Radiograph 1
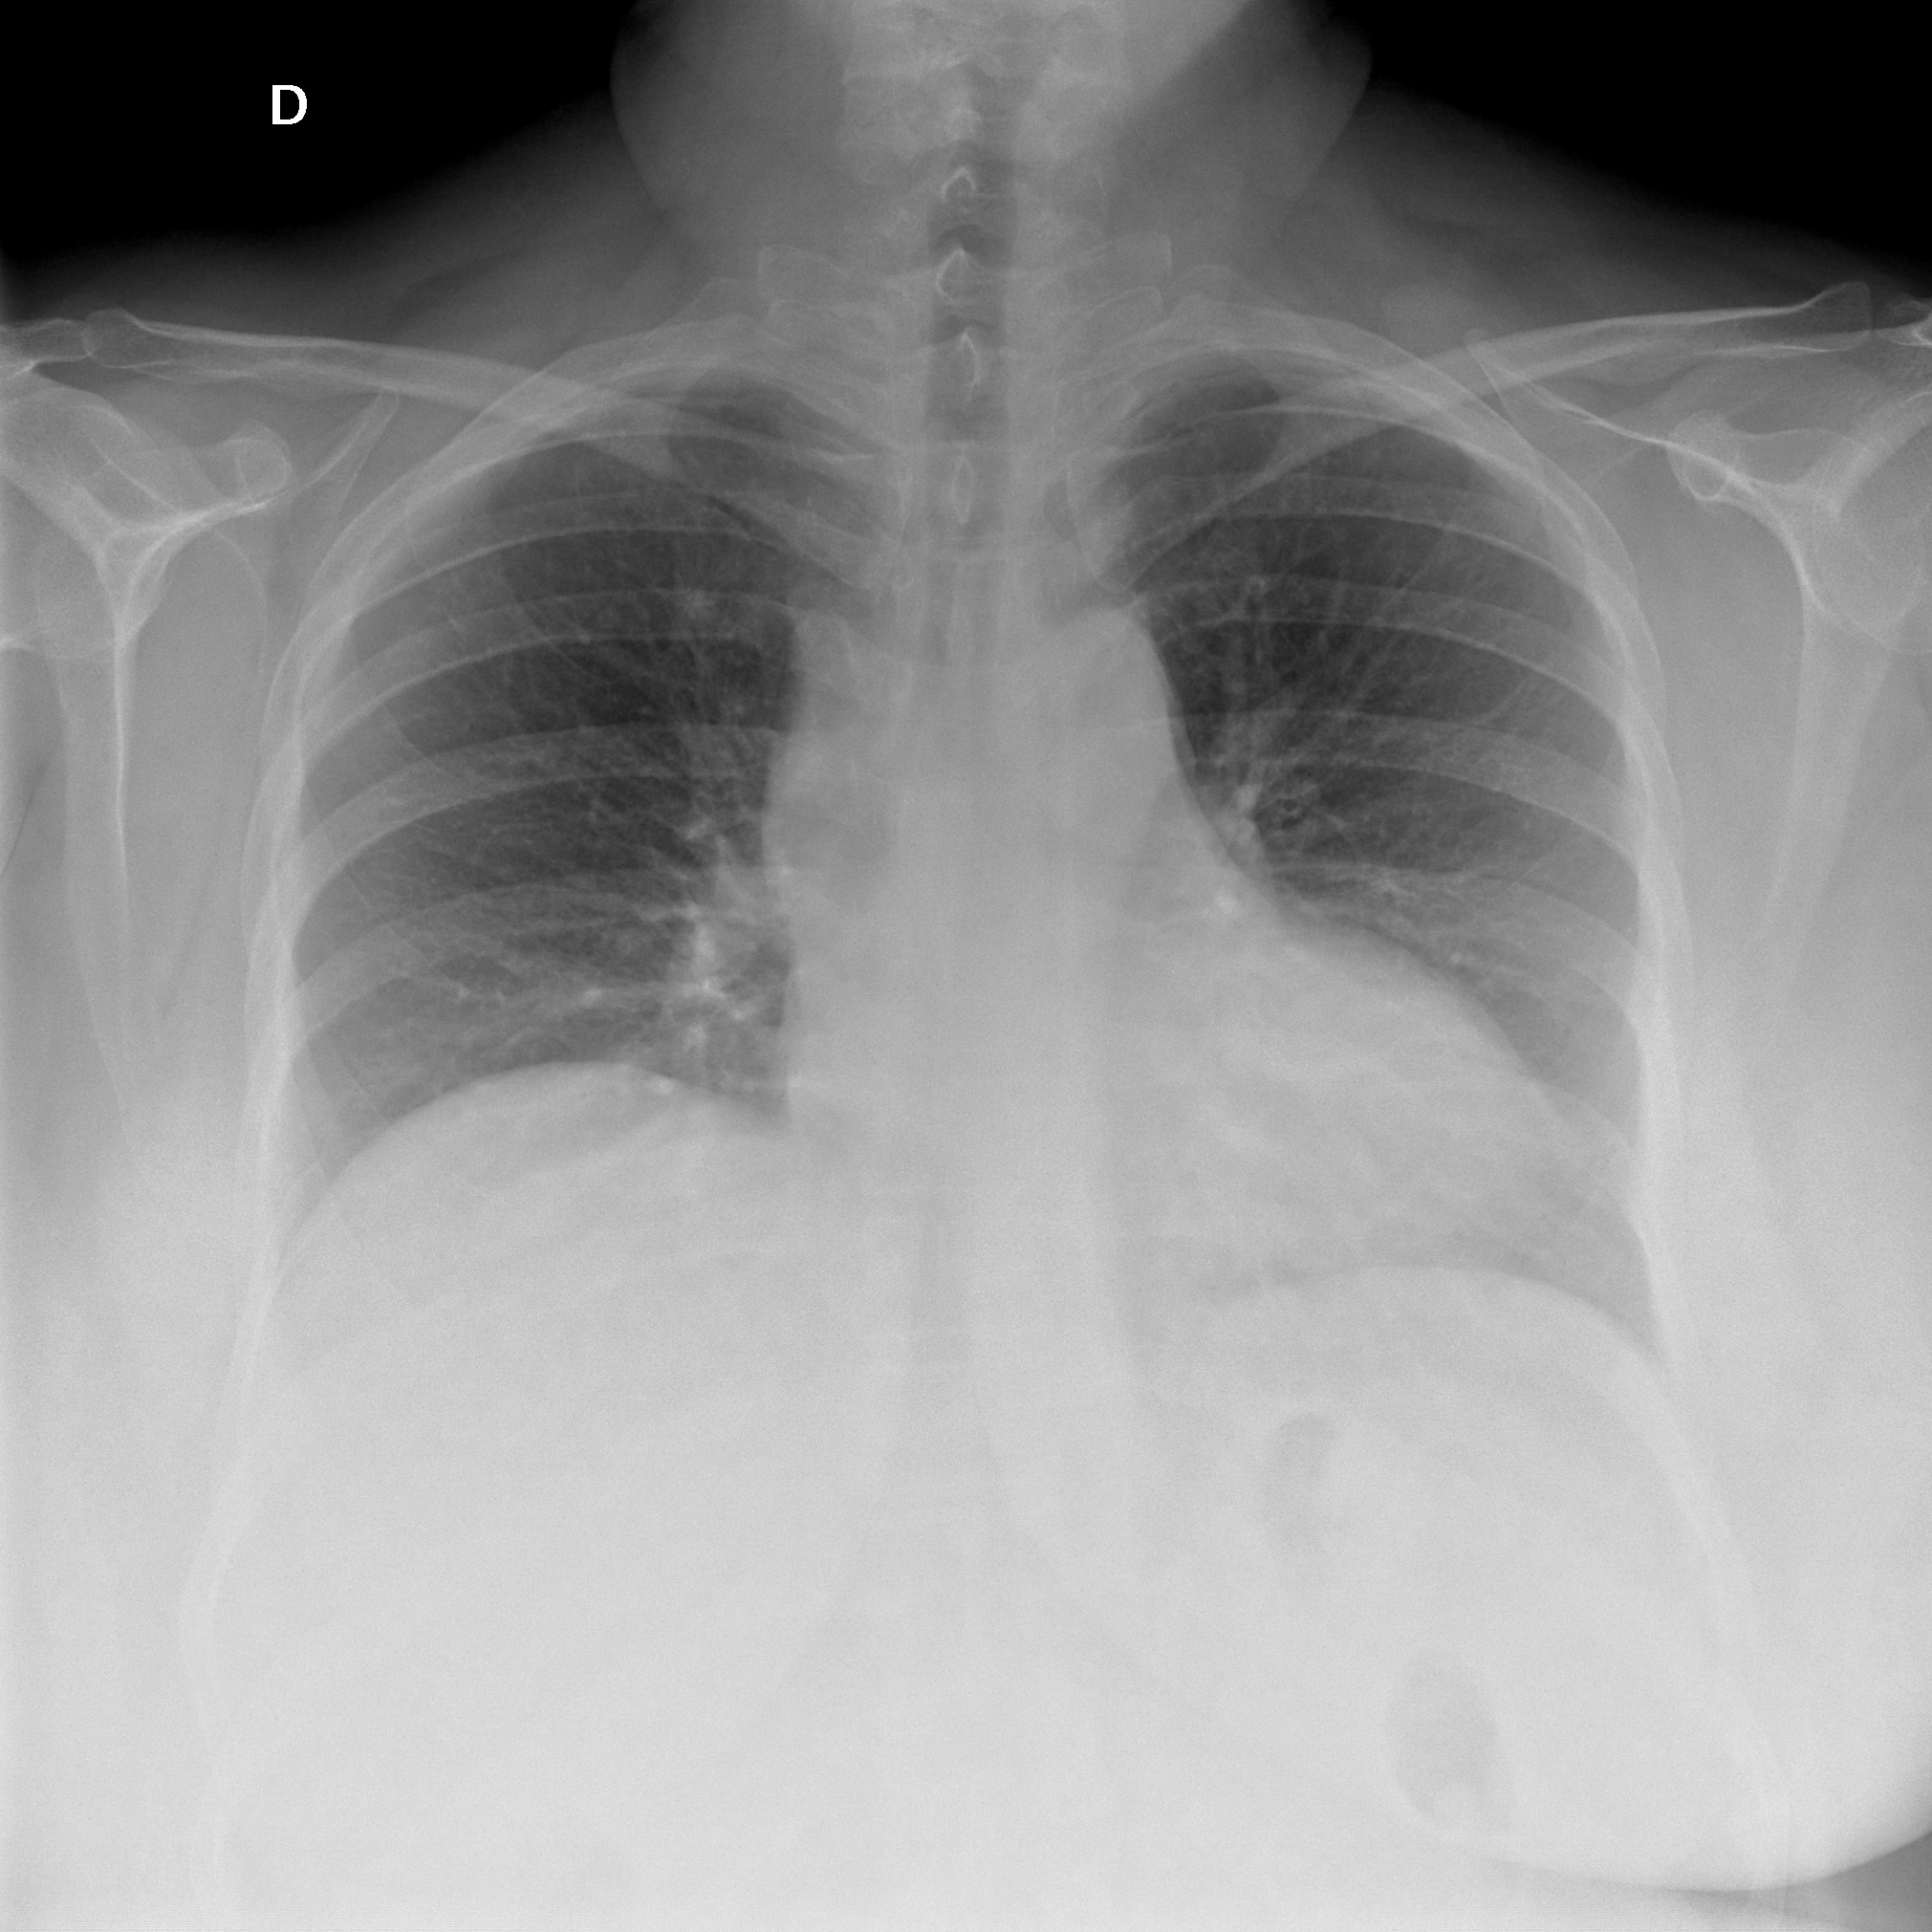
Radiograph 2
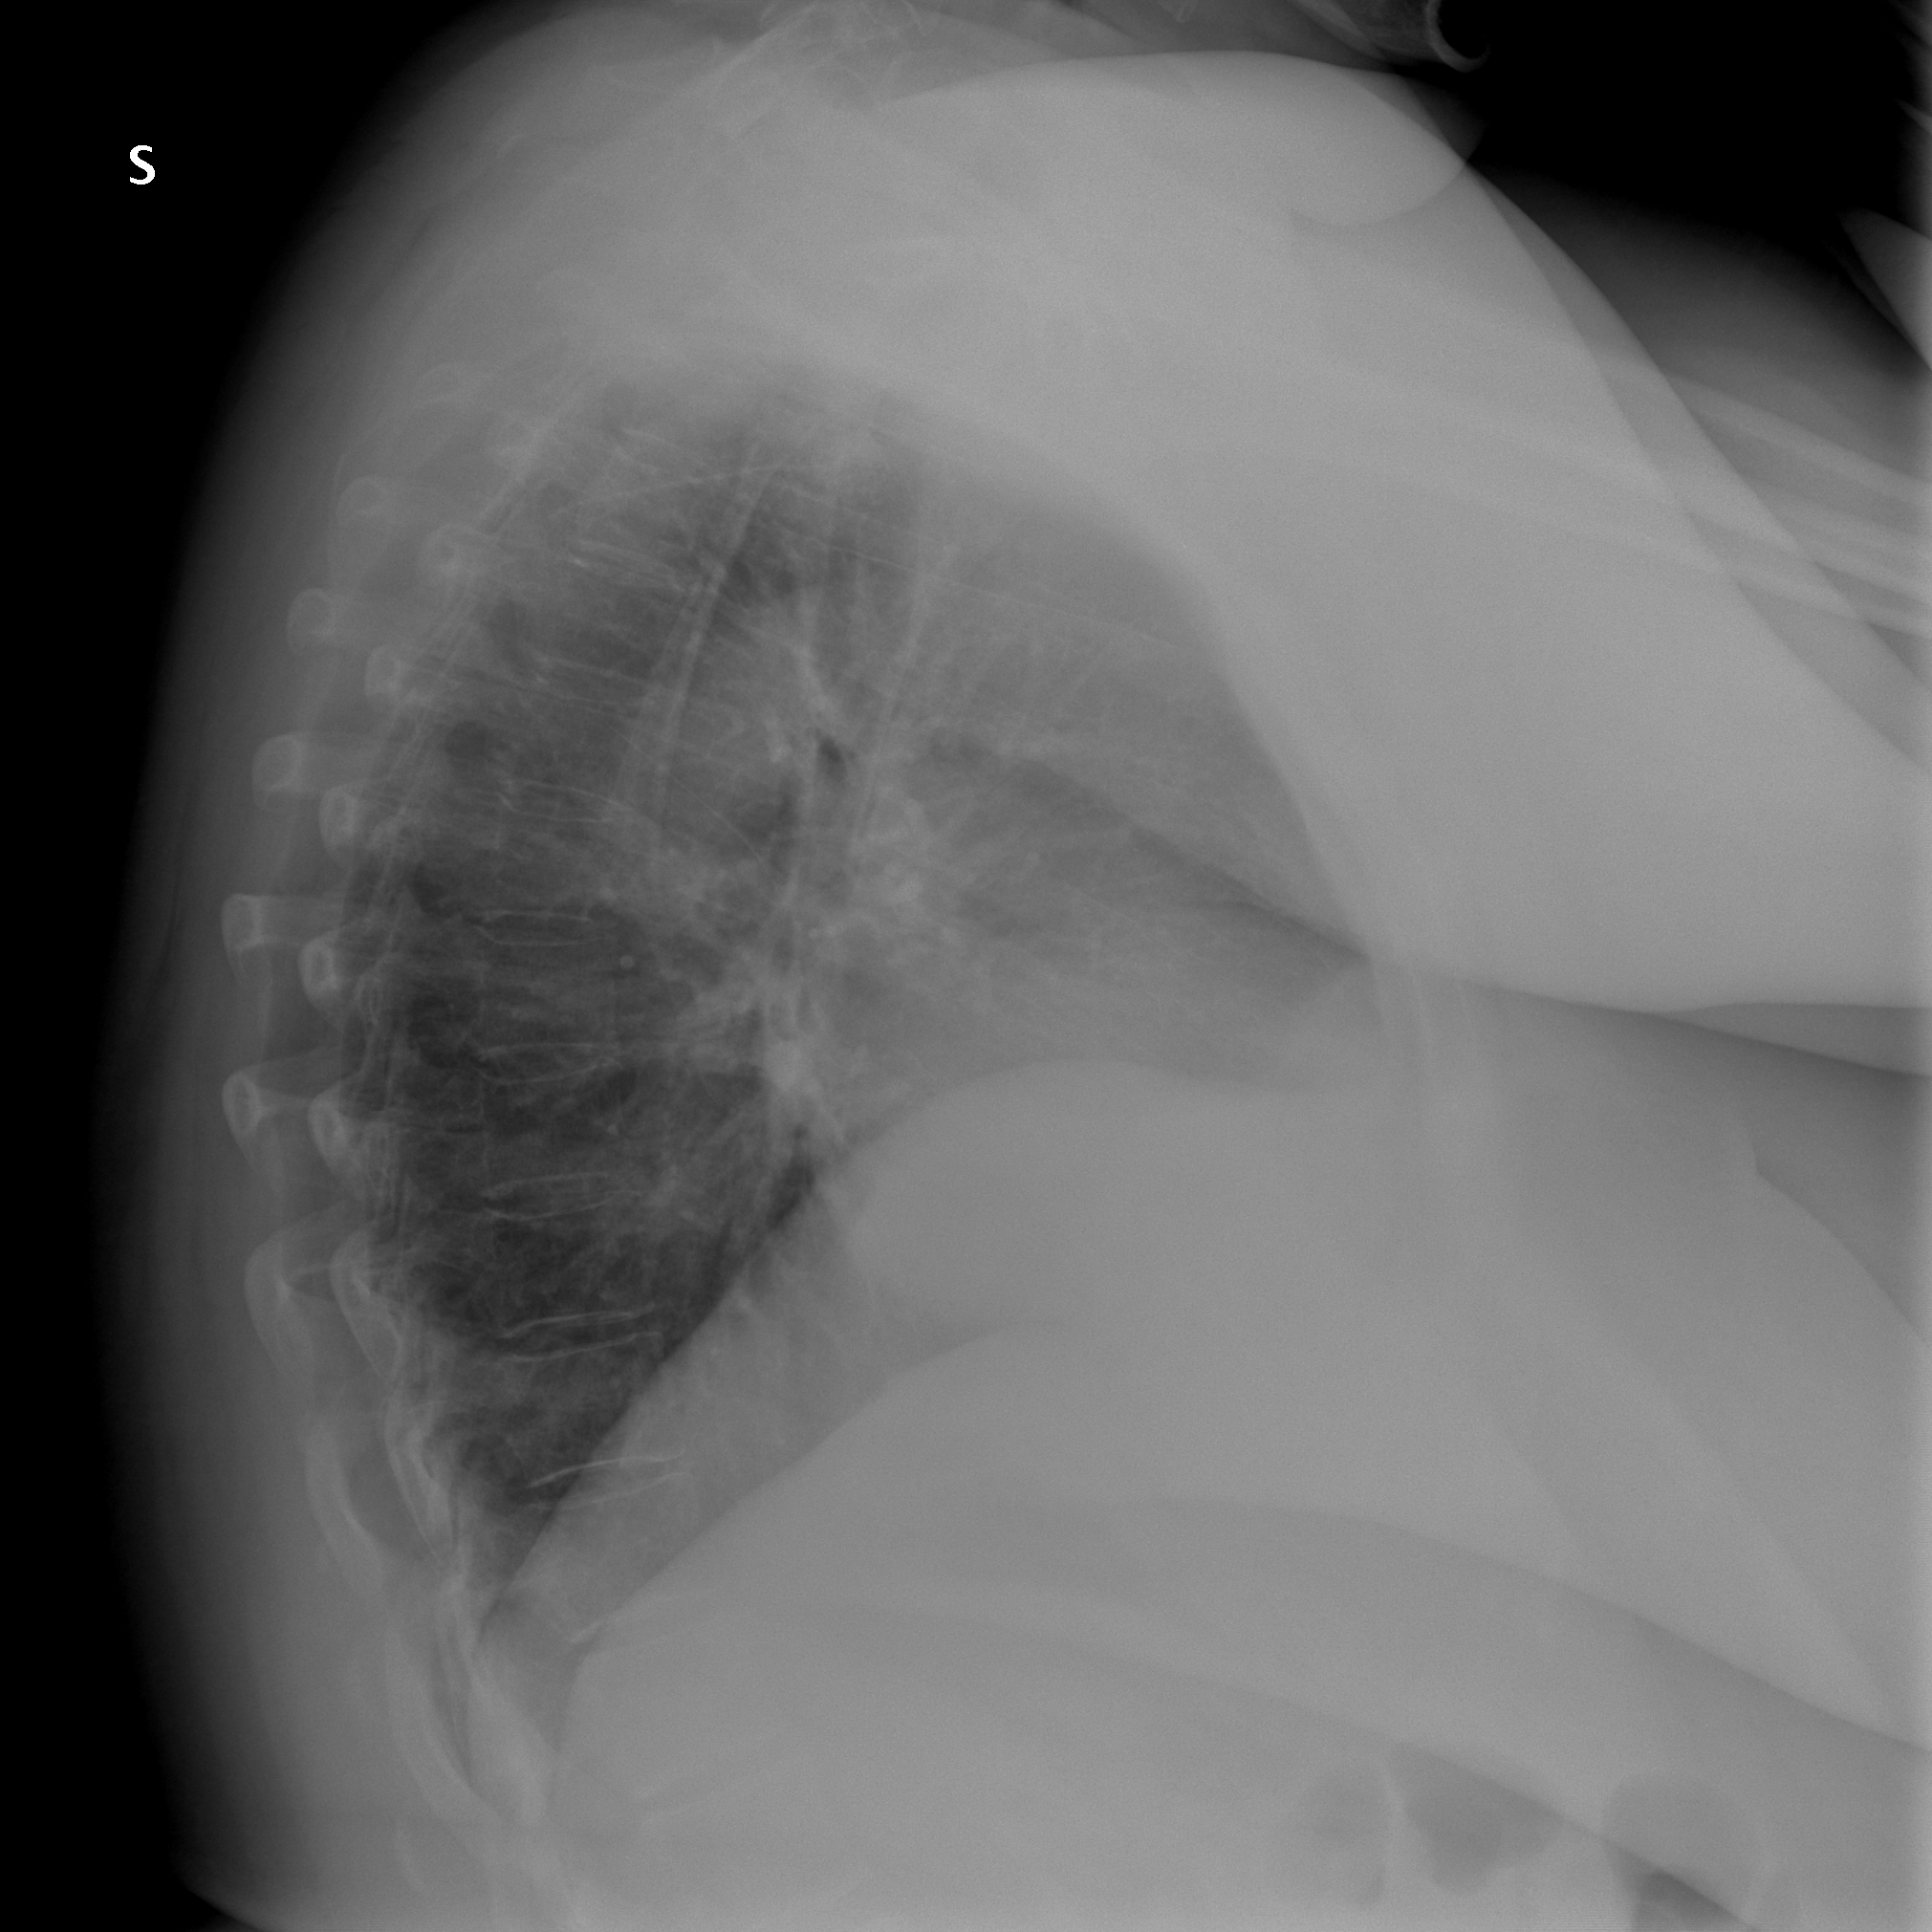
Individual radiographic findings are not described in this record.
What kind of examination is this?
Chest X-ray, two images: PA (Radiograph 1).
The patient's COVID-19 swab test came back negative.
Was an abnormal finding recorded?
No. According to the record, there is no apparent lung pathology.